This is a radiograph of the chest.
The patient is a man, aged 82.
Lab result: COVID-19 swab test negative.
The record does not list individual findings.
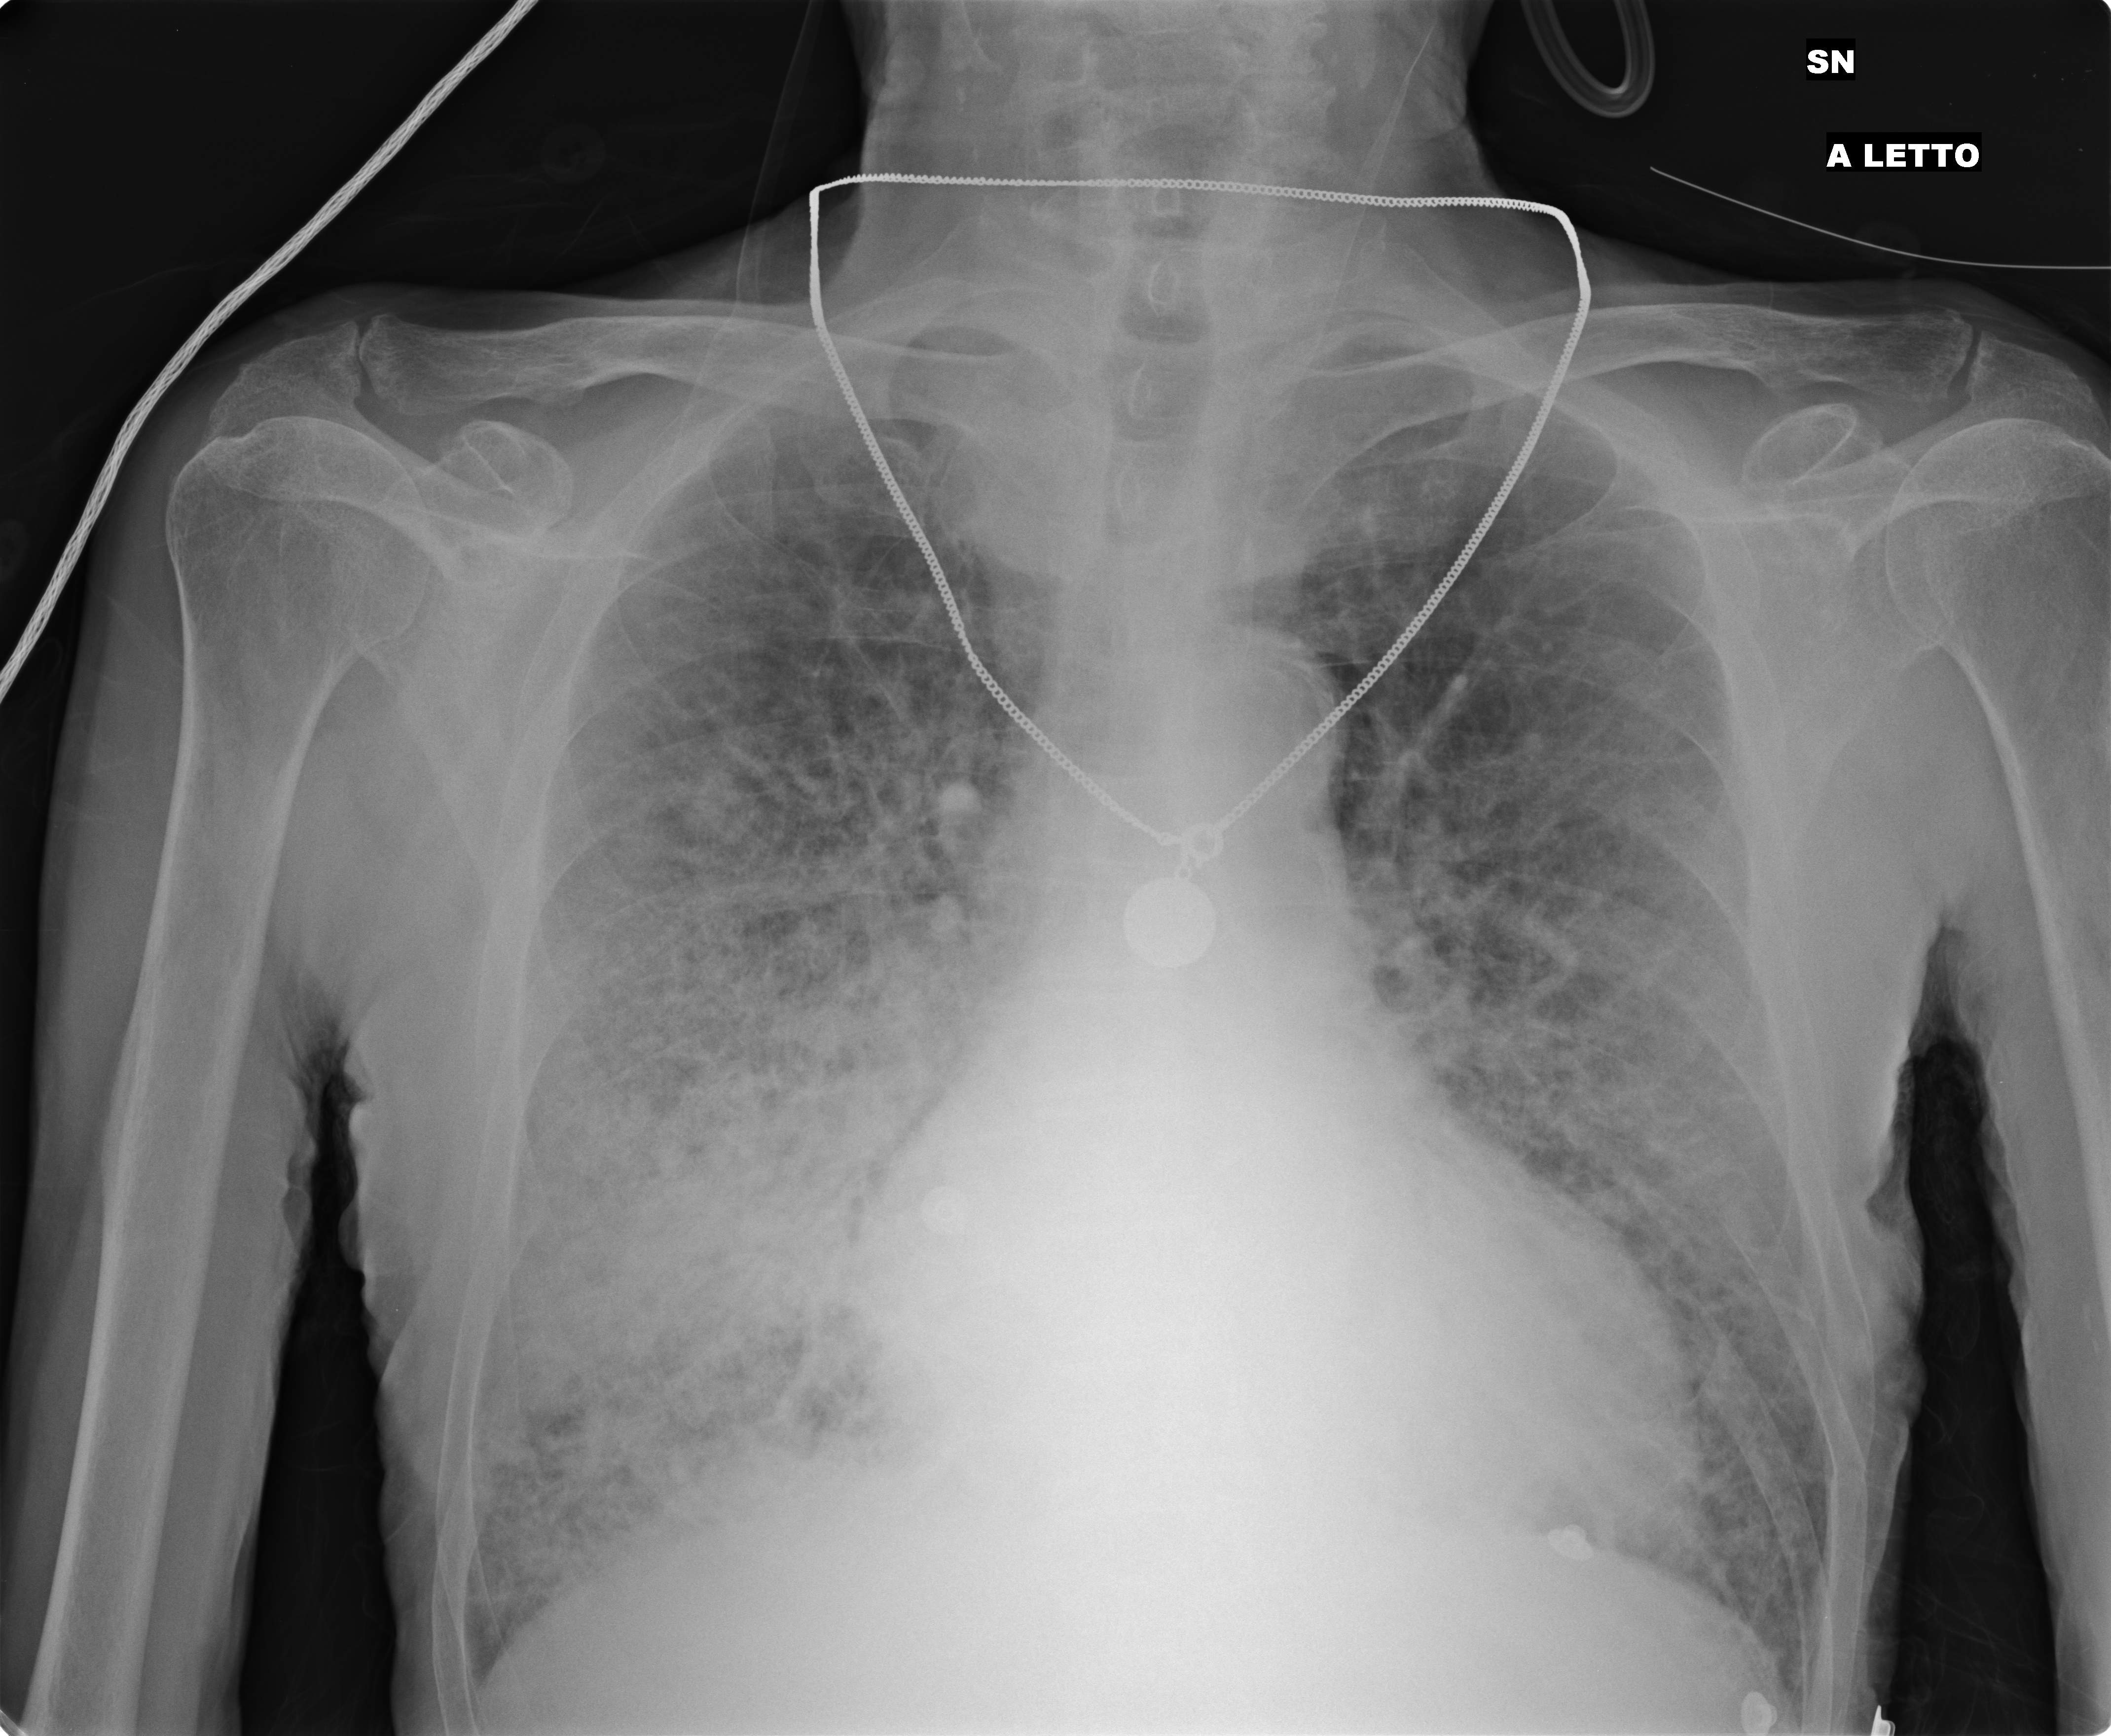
The examination was labelled abnormal by radiologists.